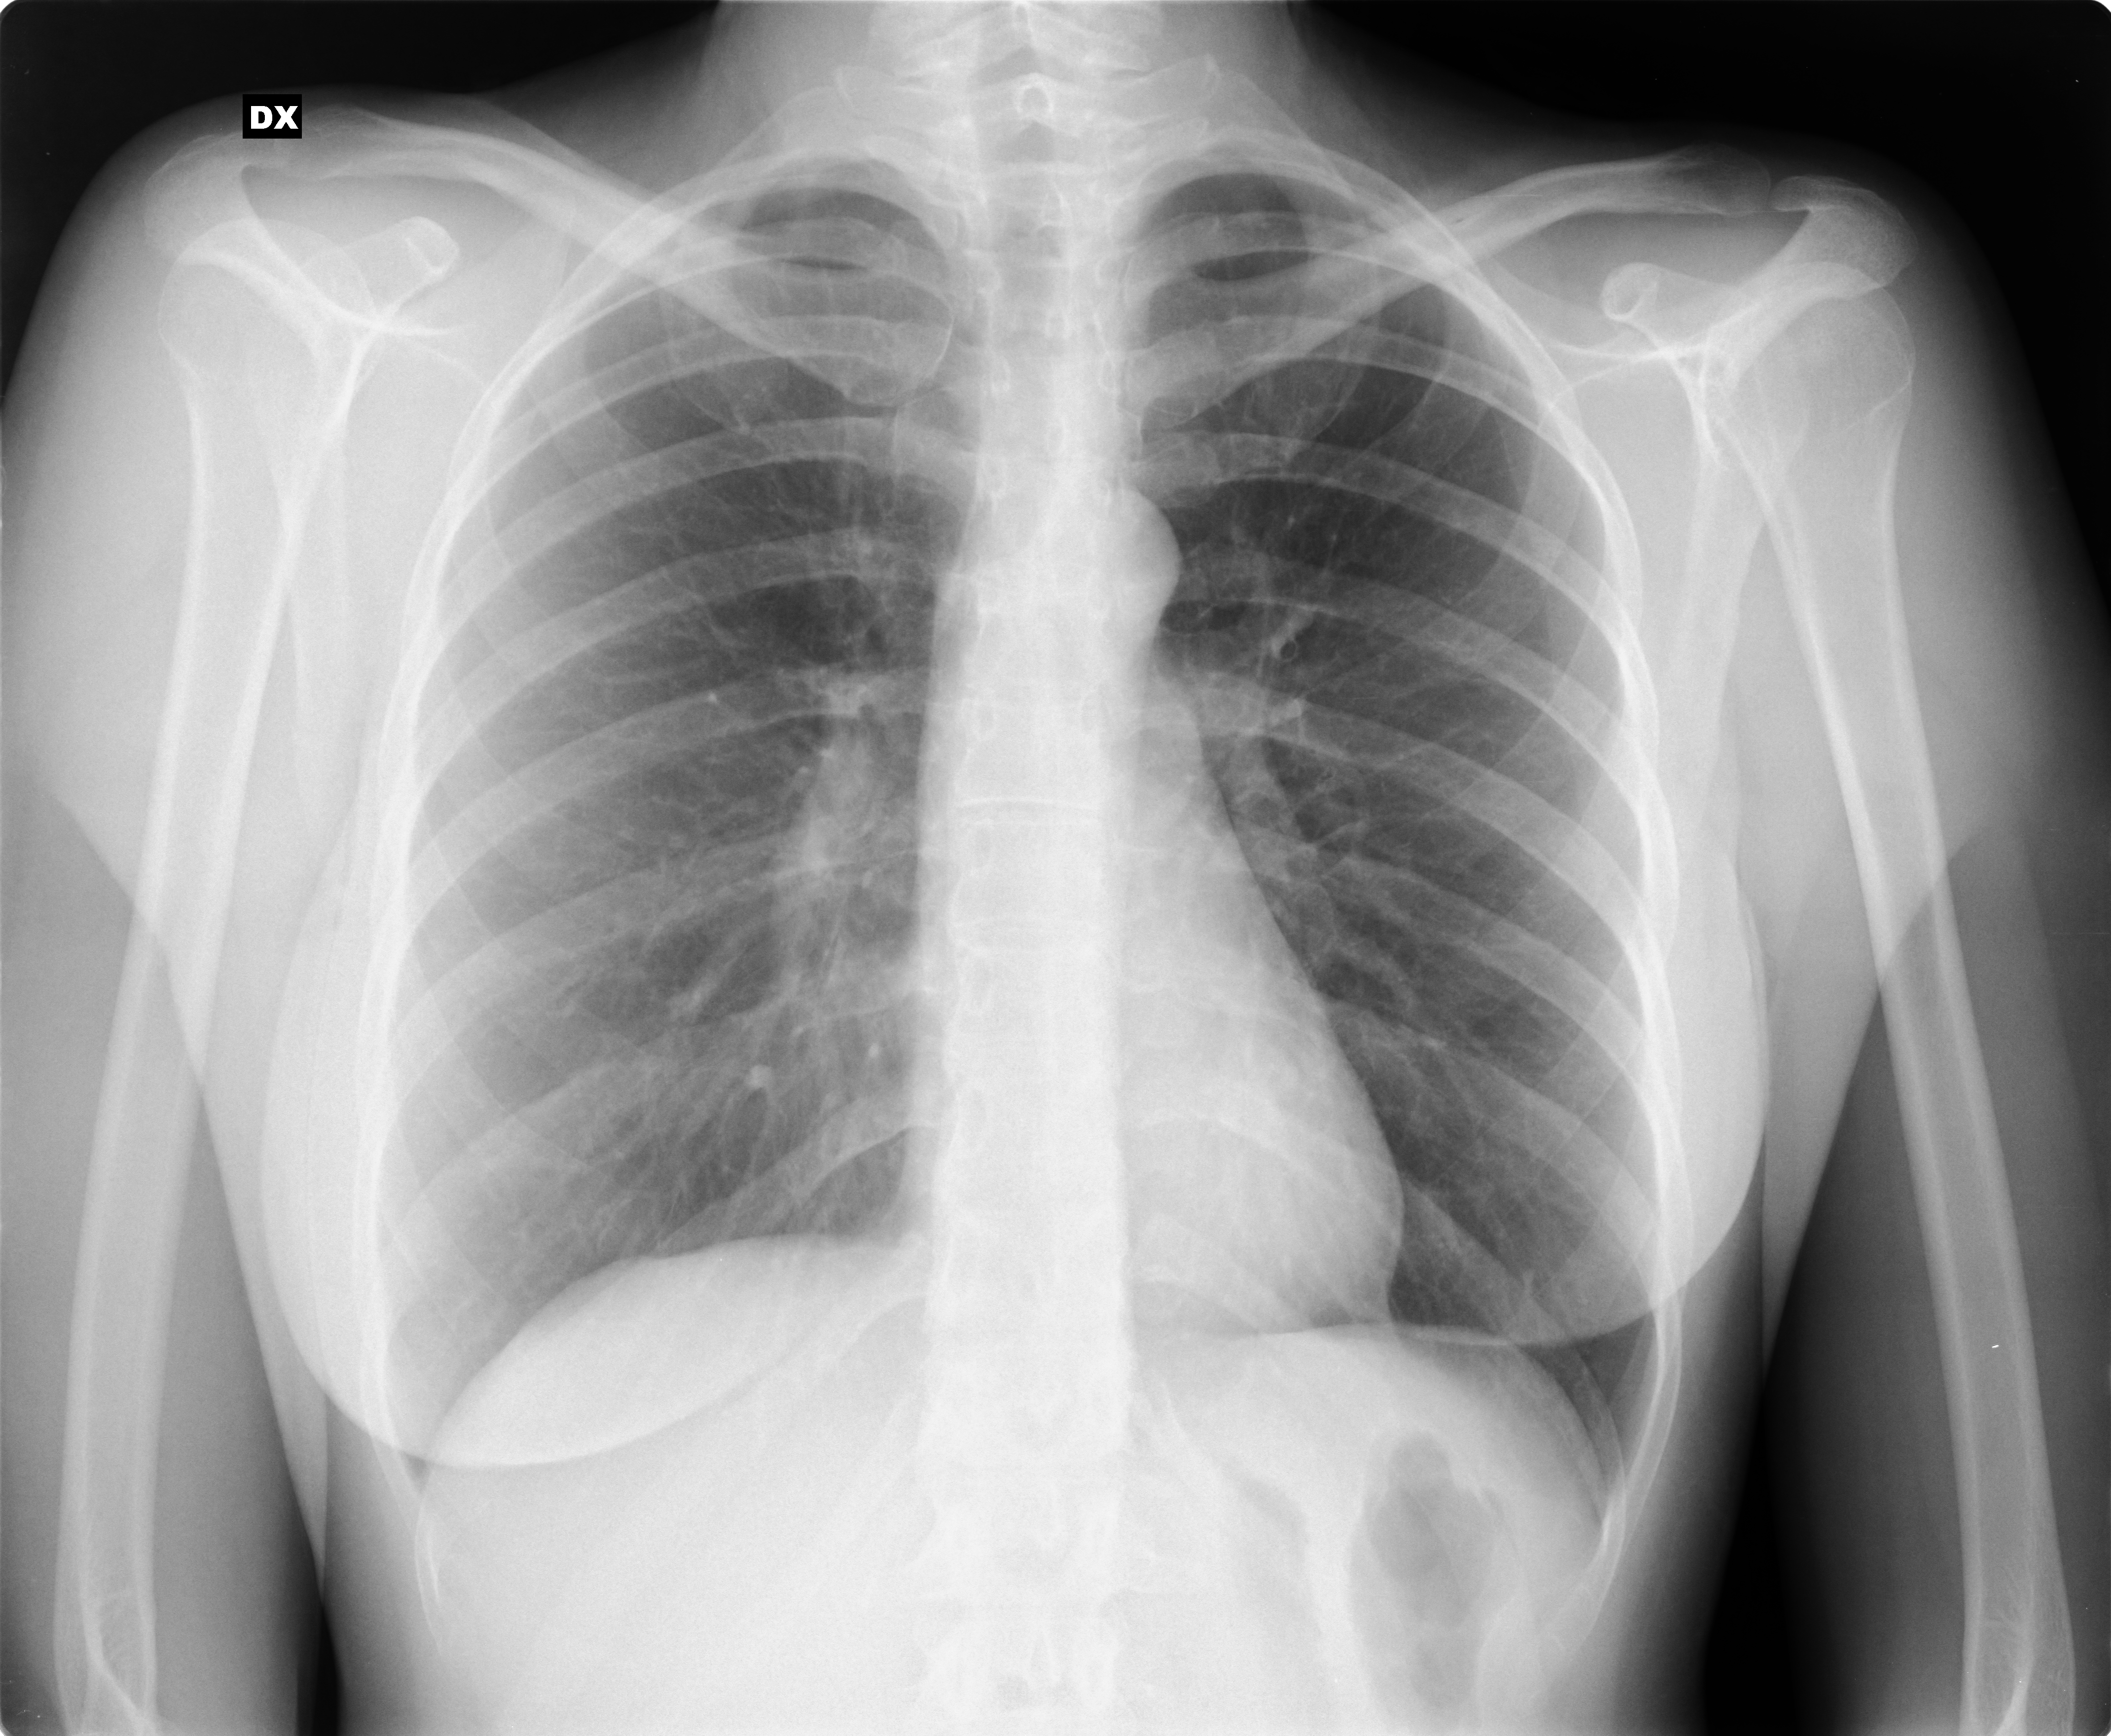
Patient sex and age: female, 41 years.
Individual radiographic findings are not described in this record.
Radiograph of the thorax.
The nasopharyngeal swab was negative for SARS-CoV-2.
On radiologist review, no apparent lung pathology was seen.